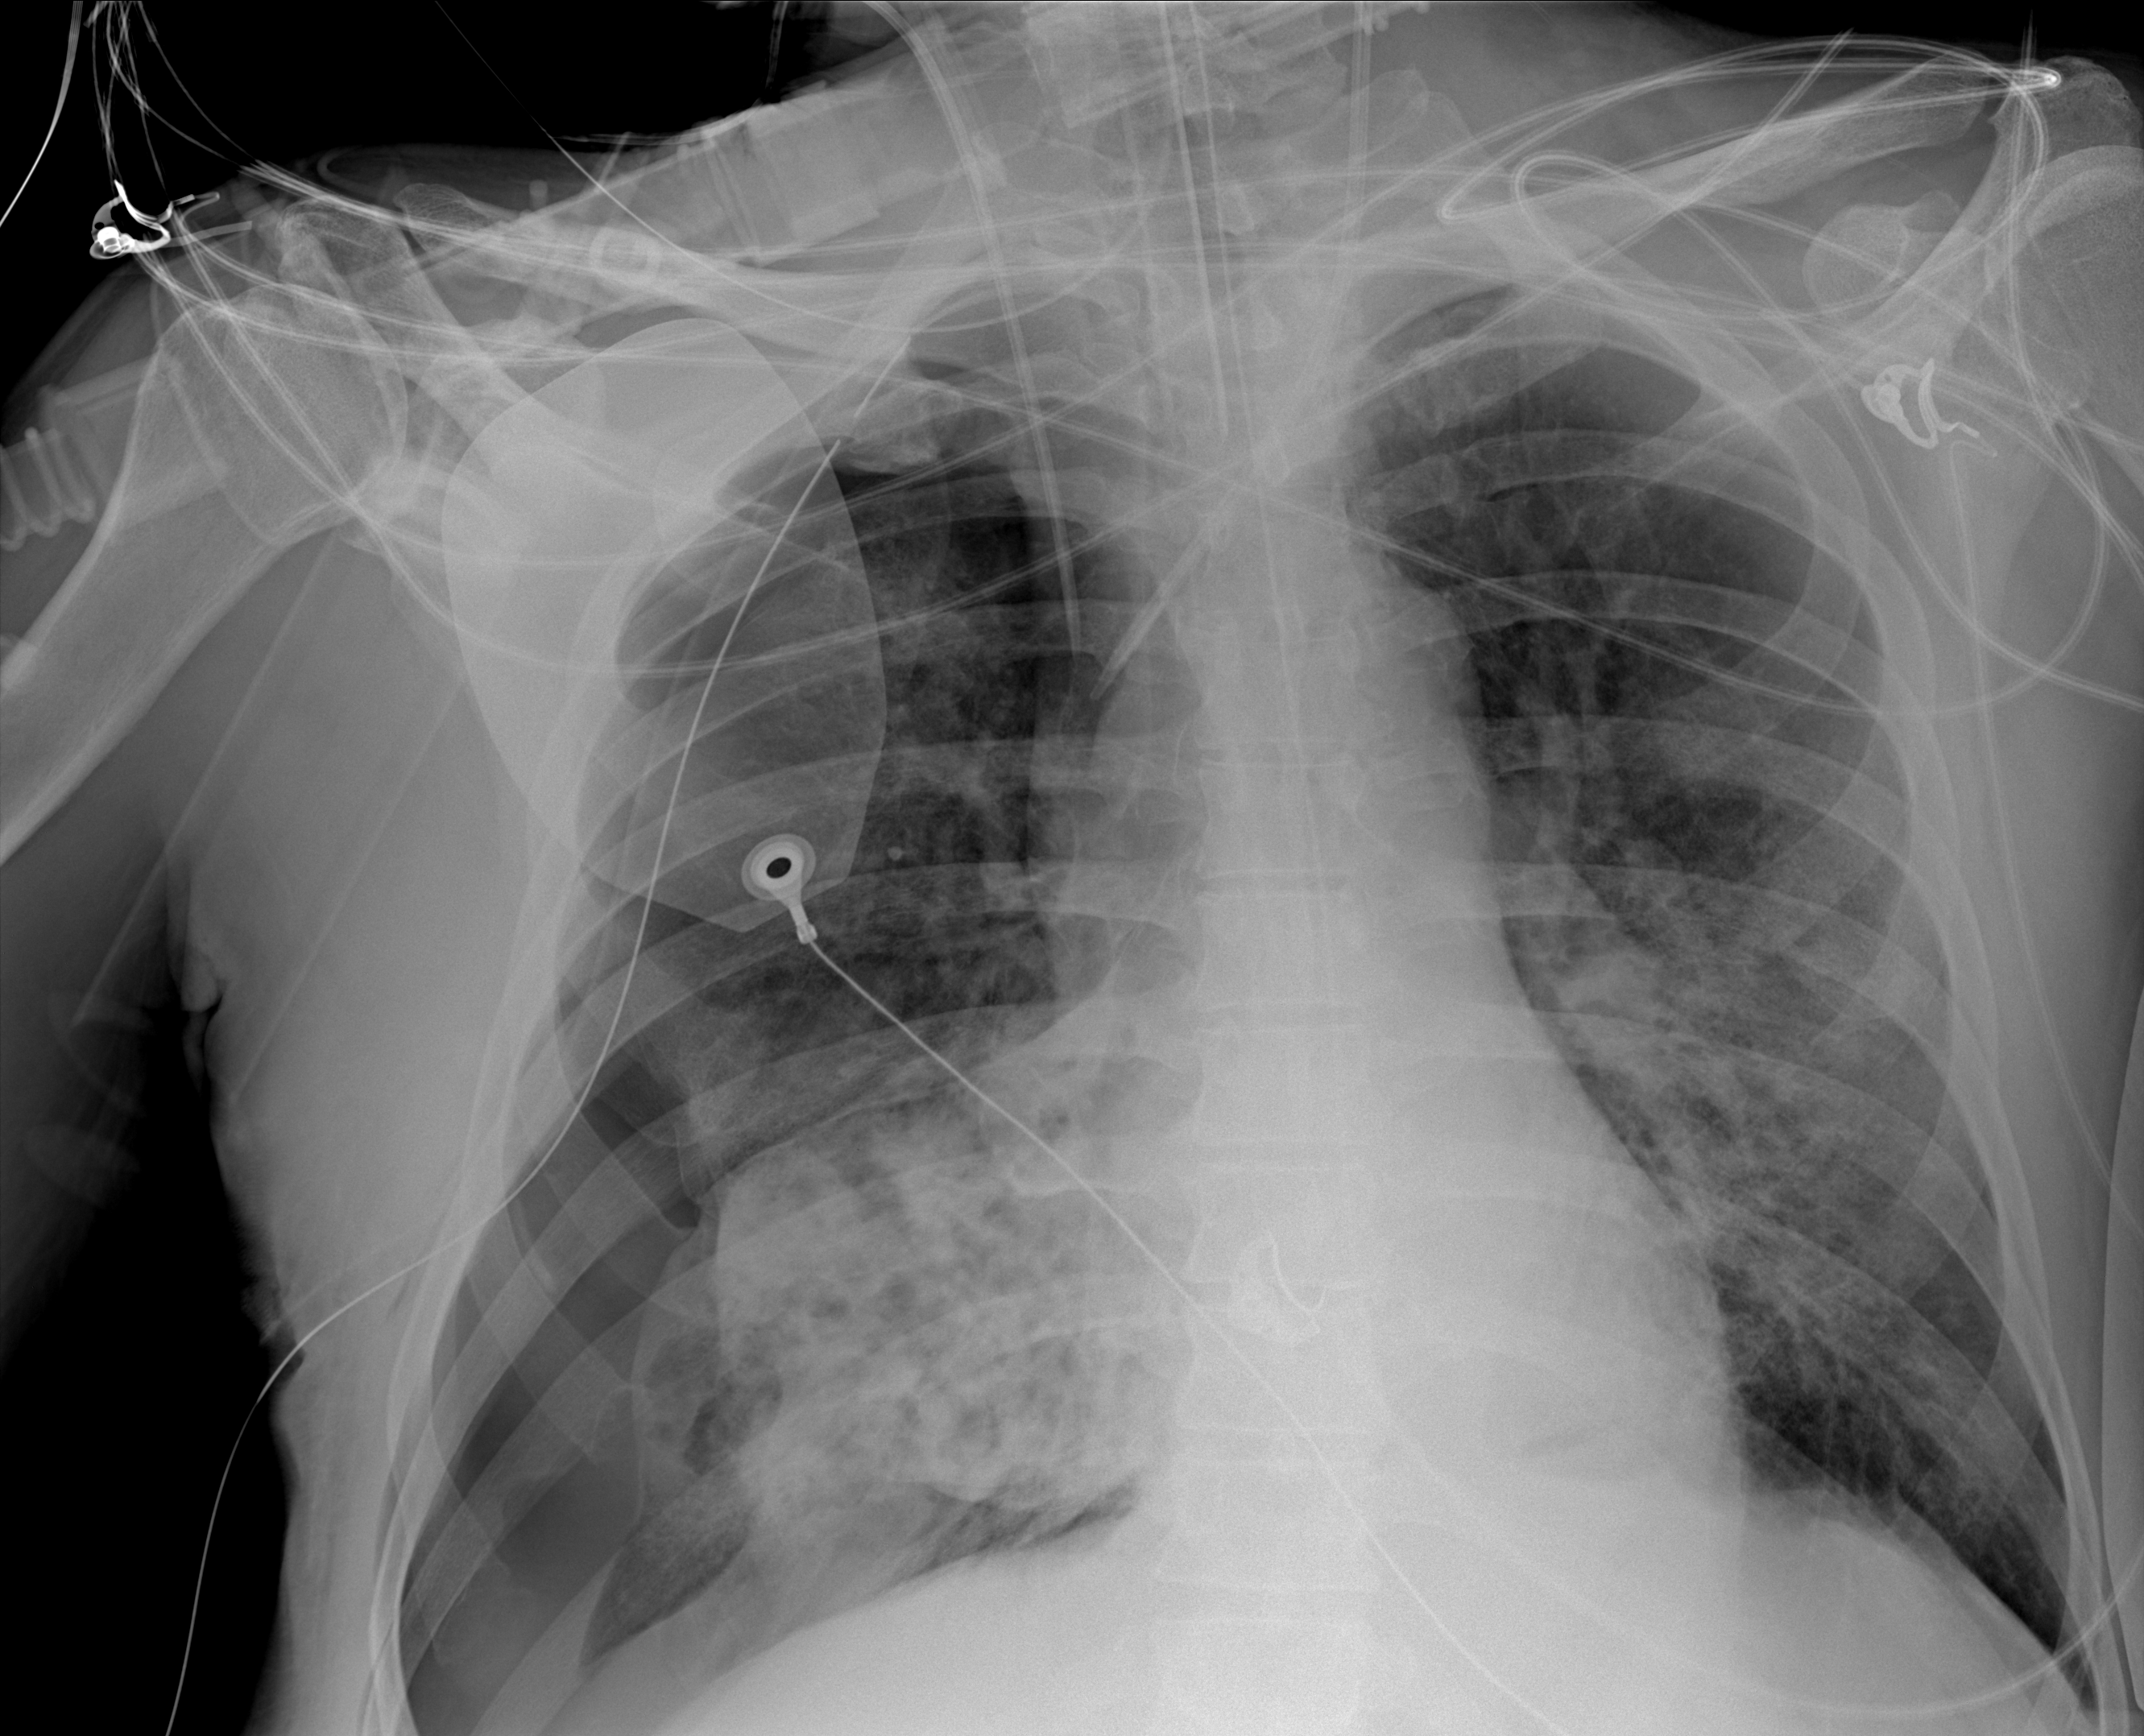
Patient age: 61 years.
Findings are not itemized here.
Examination: chest X-ray
Projection: anteroposterior (AP)
Sex: male
Radiologist review: abnormal (finding recorded)
COVID-19 swab: positive